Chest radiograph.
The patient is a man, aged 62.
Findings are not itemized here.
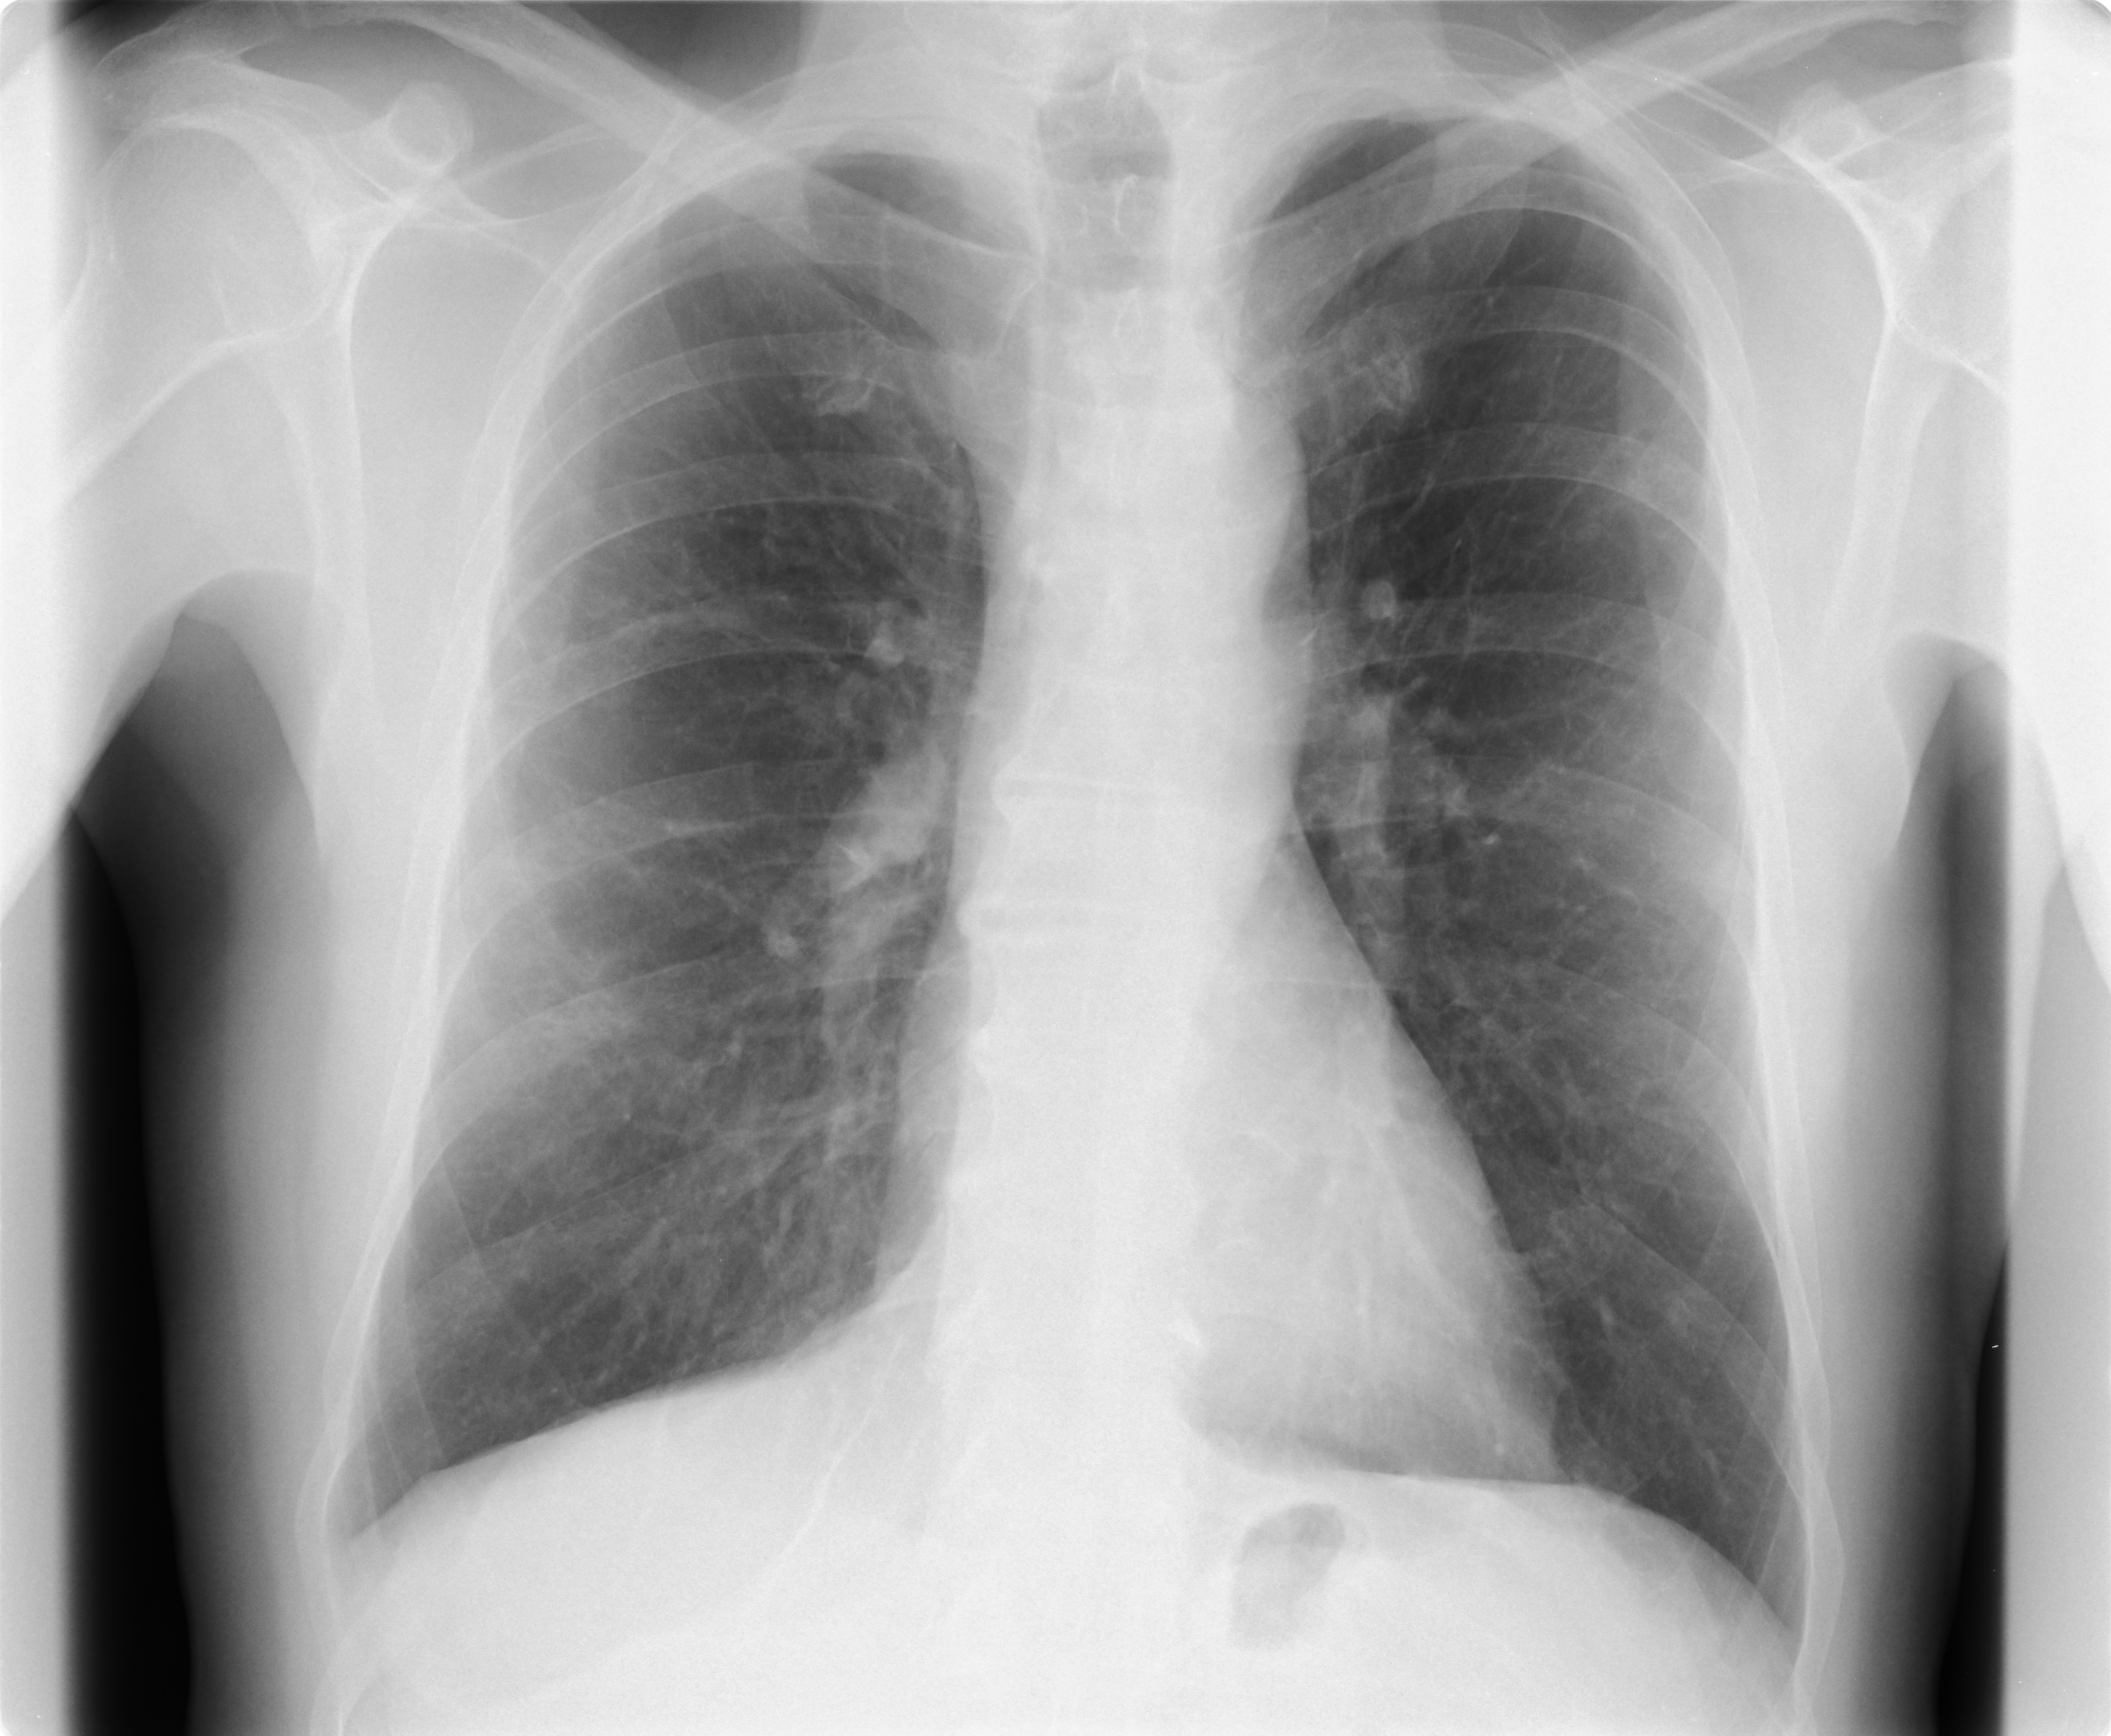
Laboratory testing of a nasopharyngeal swab was positive for SARS-CoV-2.
On radiologist review, no apparent lung pathology was seen.